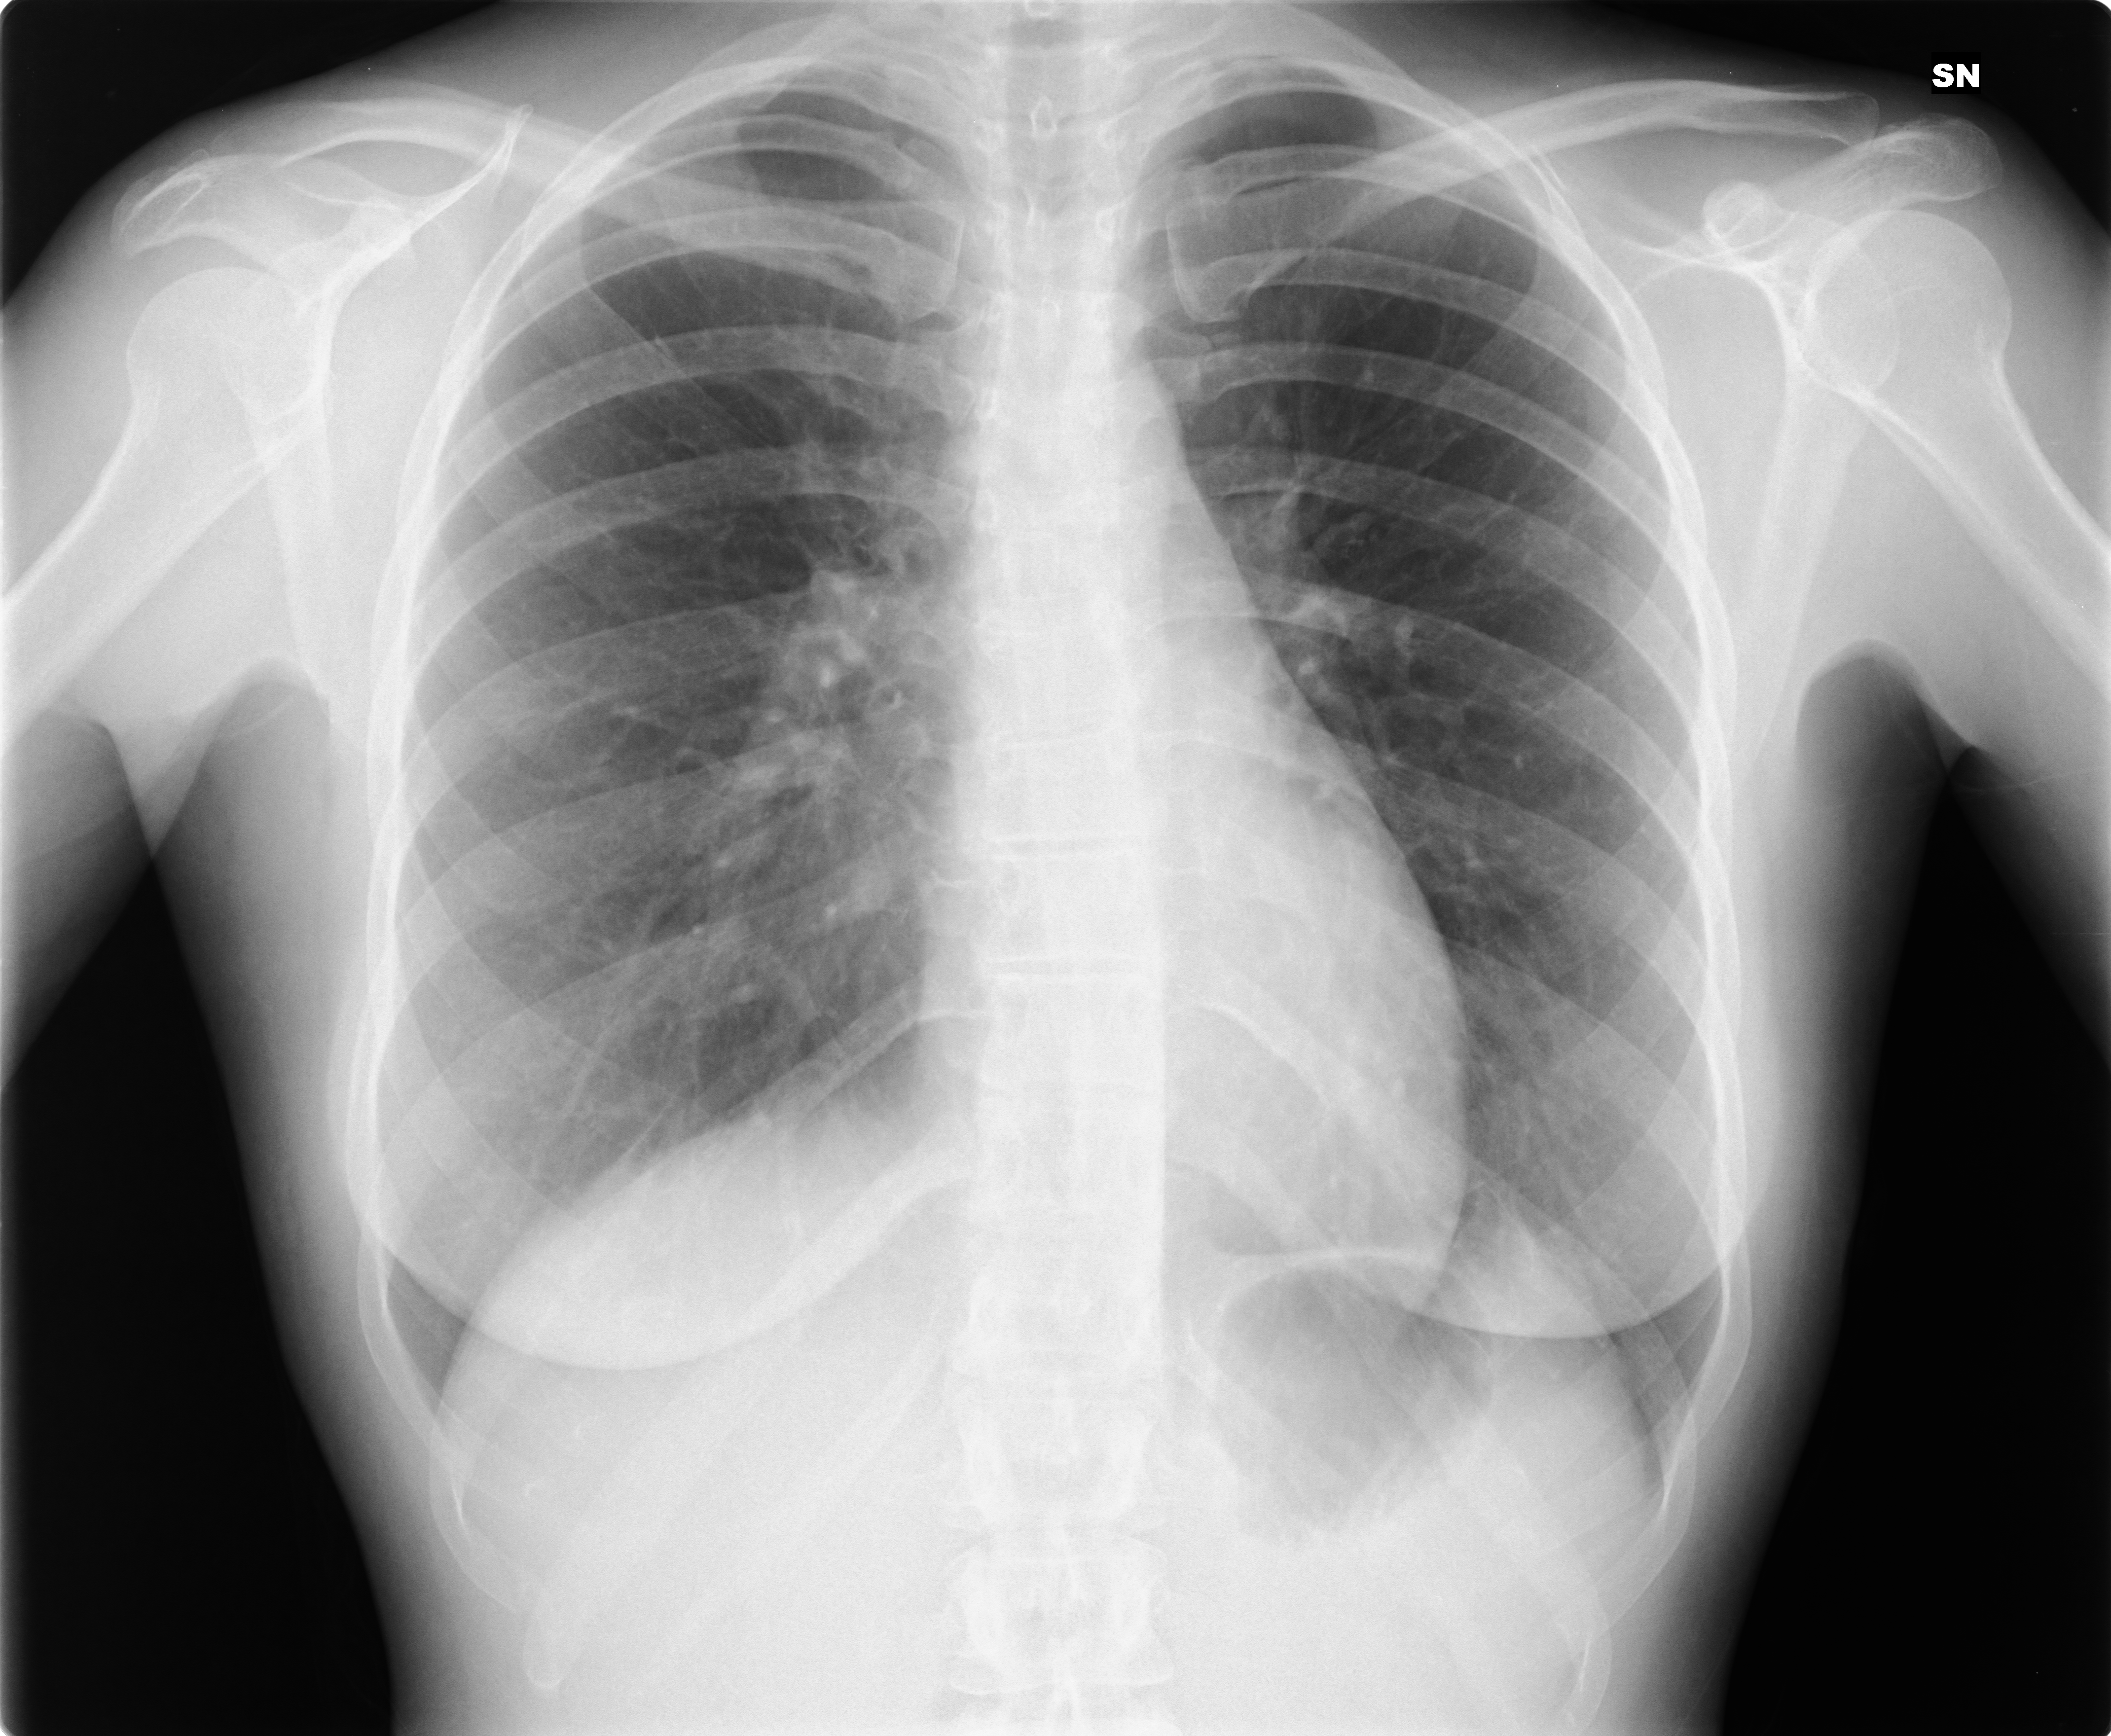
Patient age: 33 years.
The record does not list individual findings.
{
  "study": "chest radiograph",
  "patient_sex": "female",
  "sars_cov_2_swab": "negative (virus not detected)",
  "radiologist_label": "no apparent lung pathology"
}